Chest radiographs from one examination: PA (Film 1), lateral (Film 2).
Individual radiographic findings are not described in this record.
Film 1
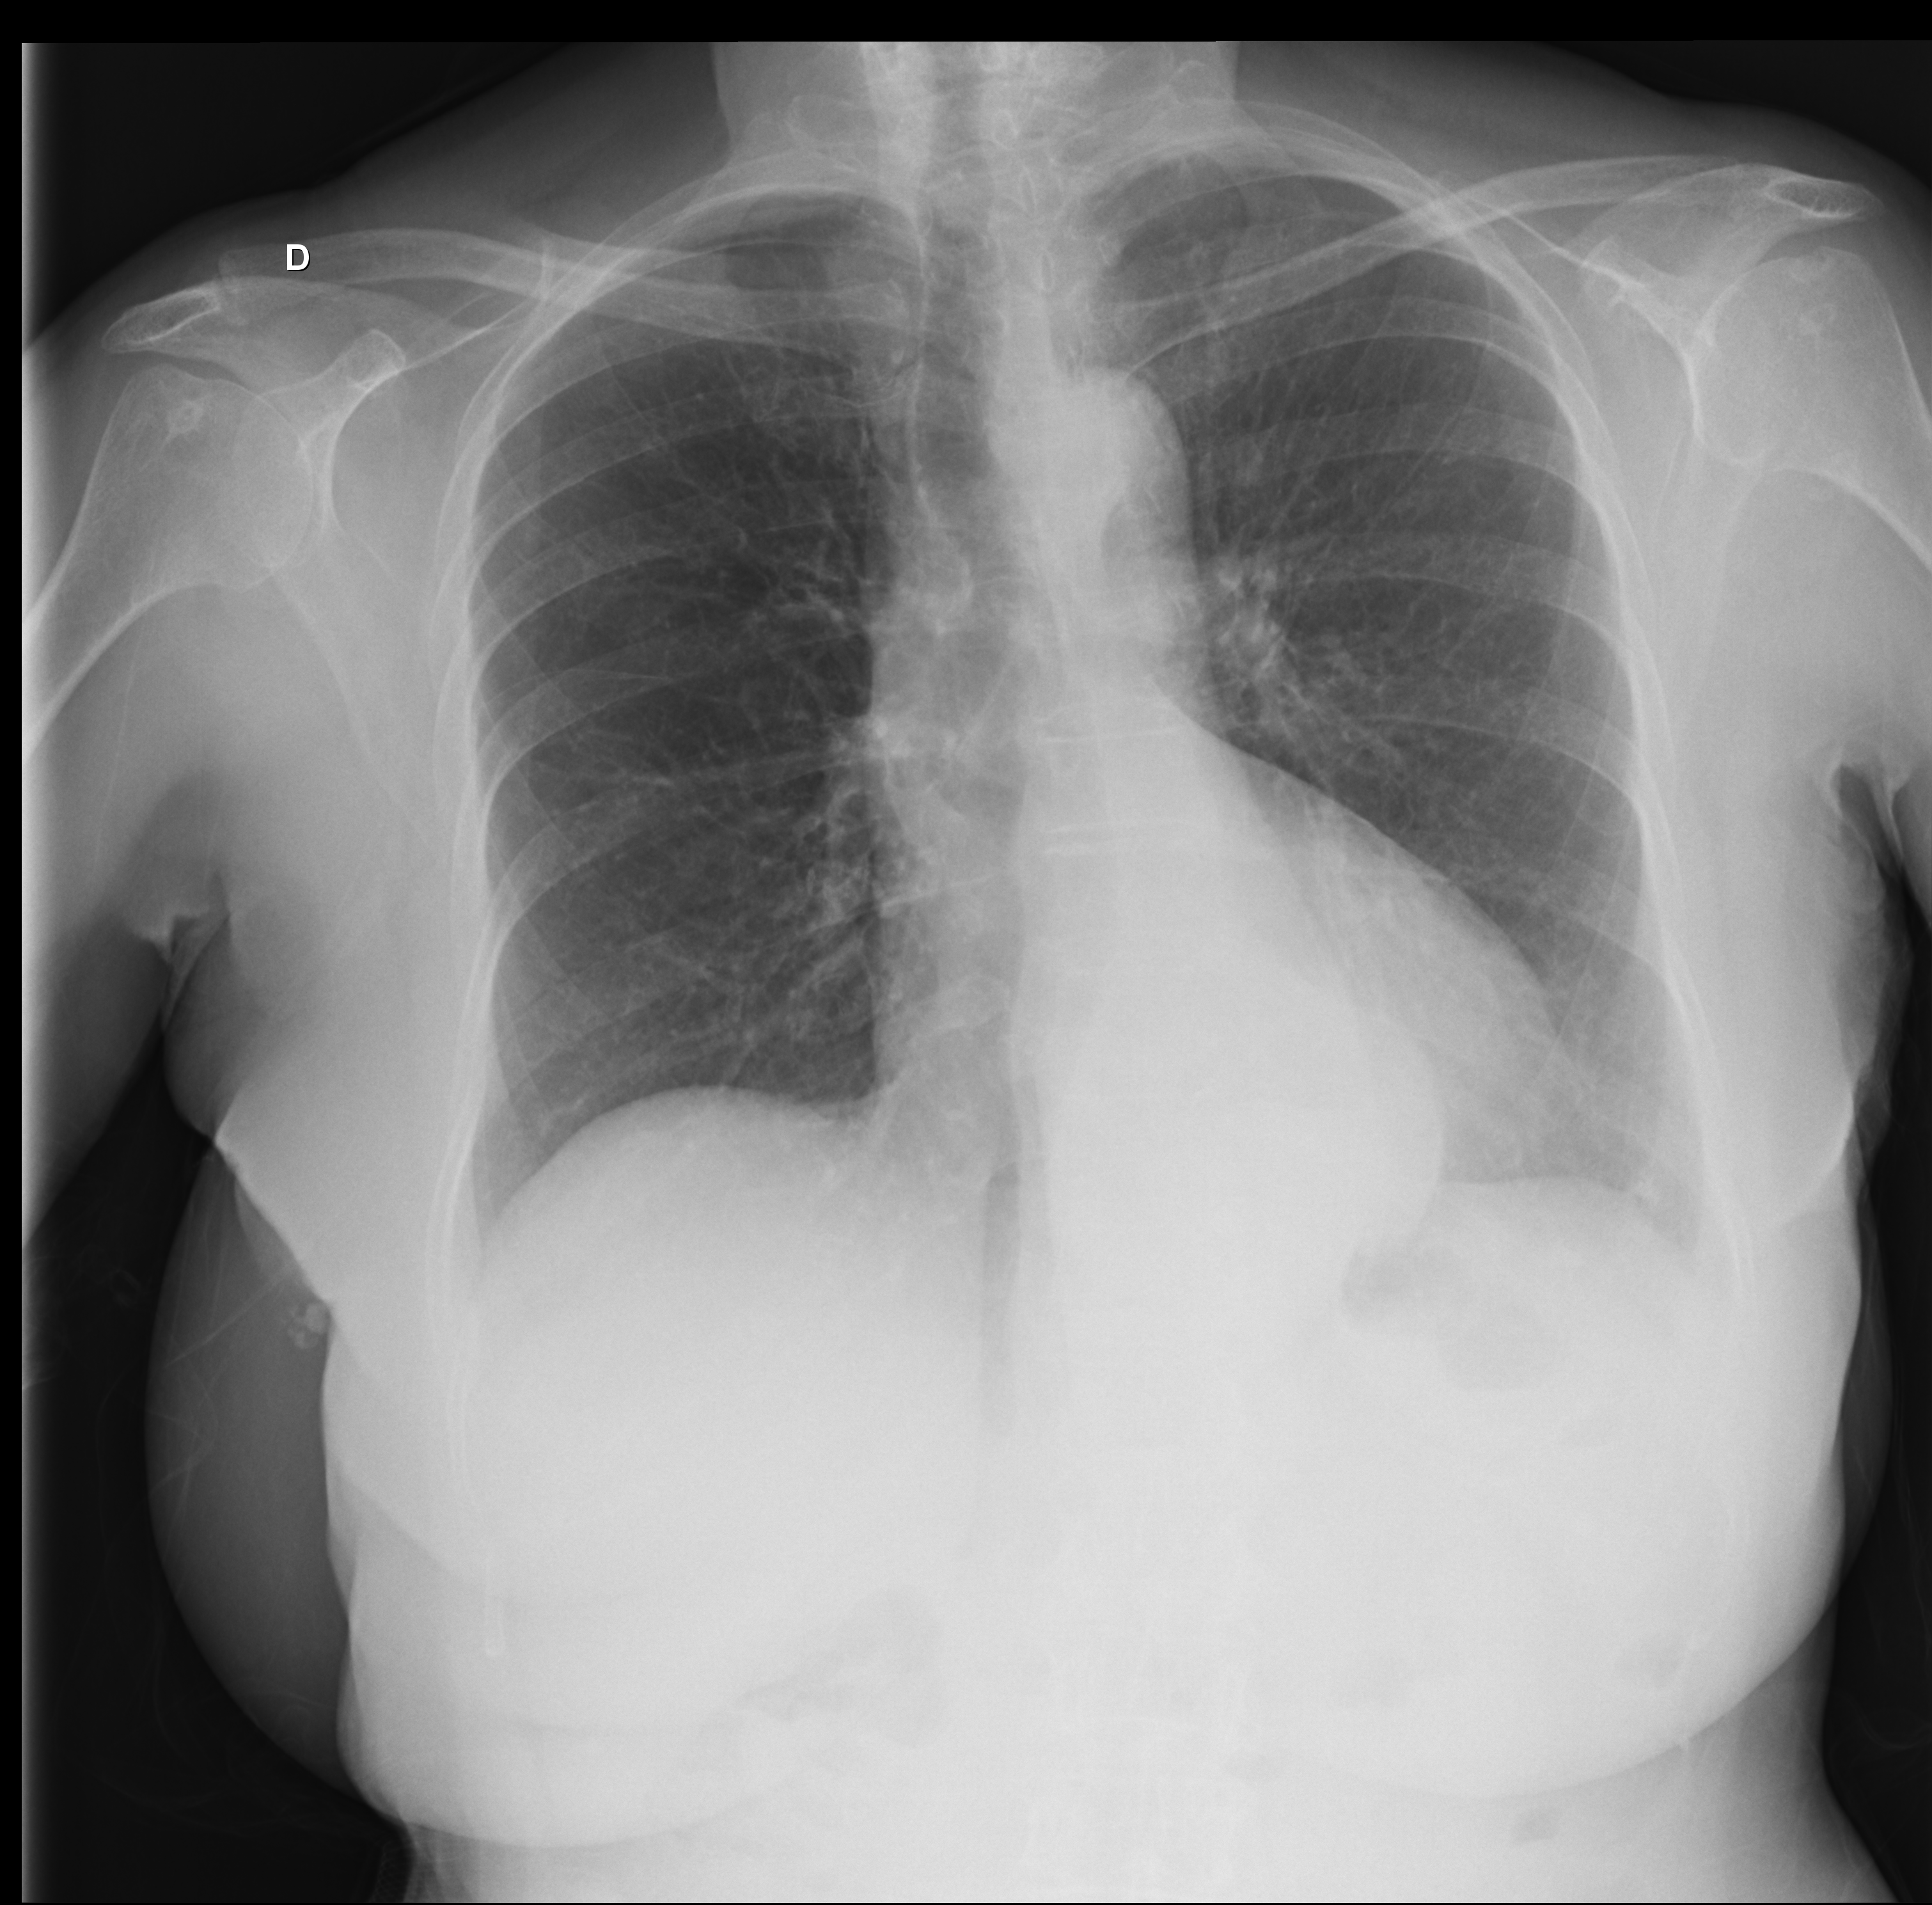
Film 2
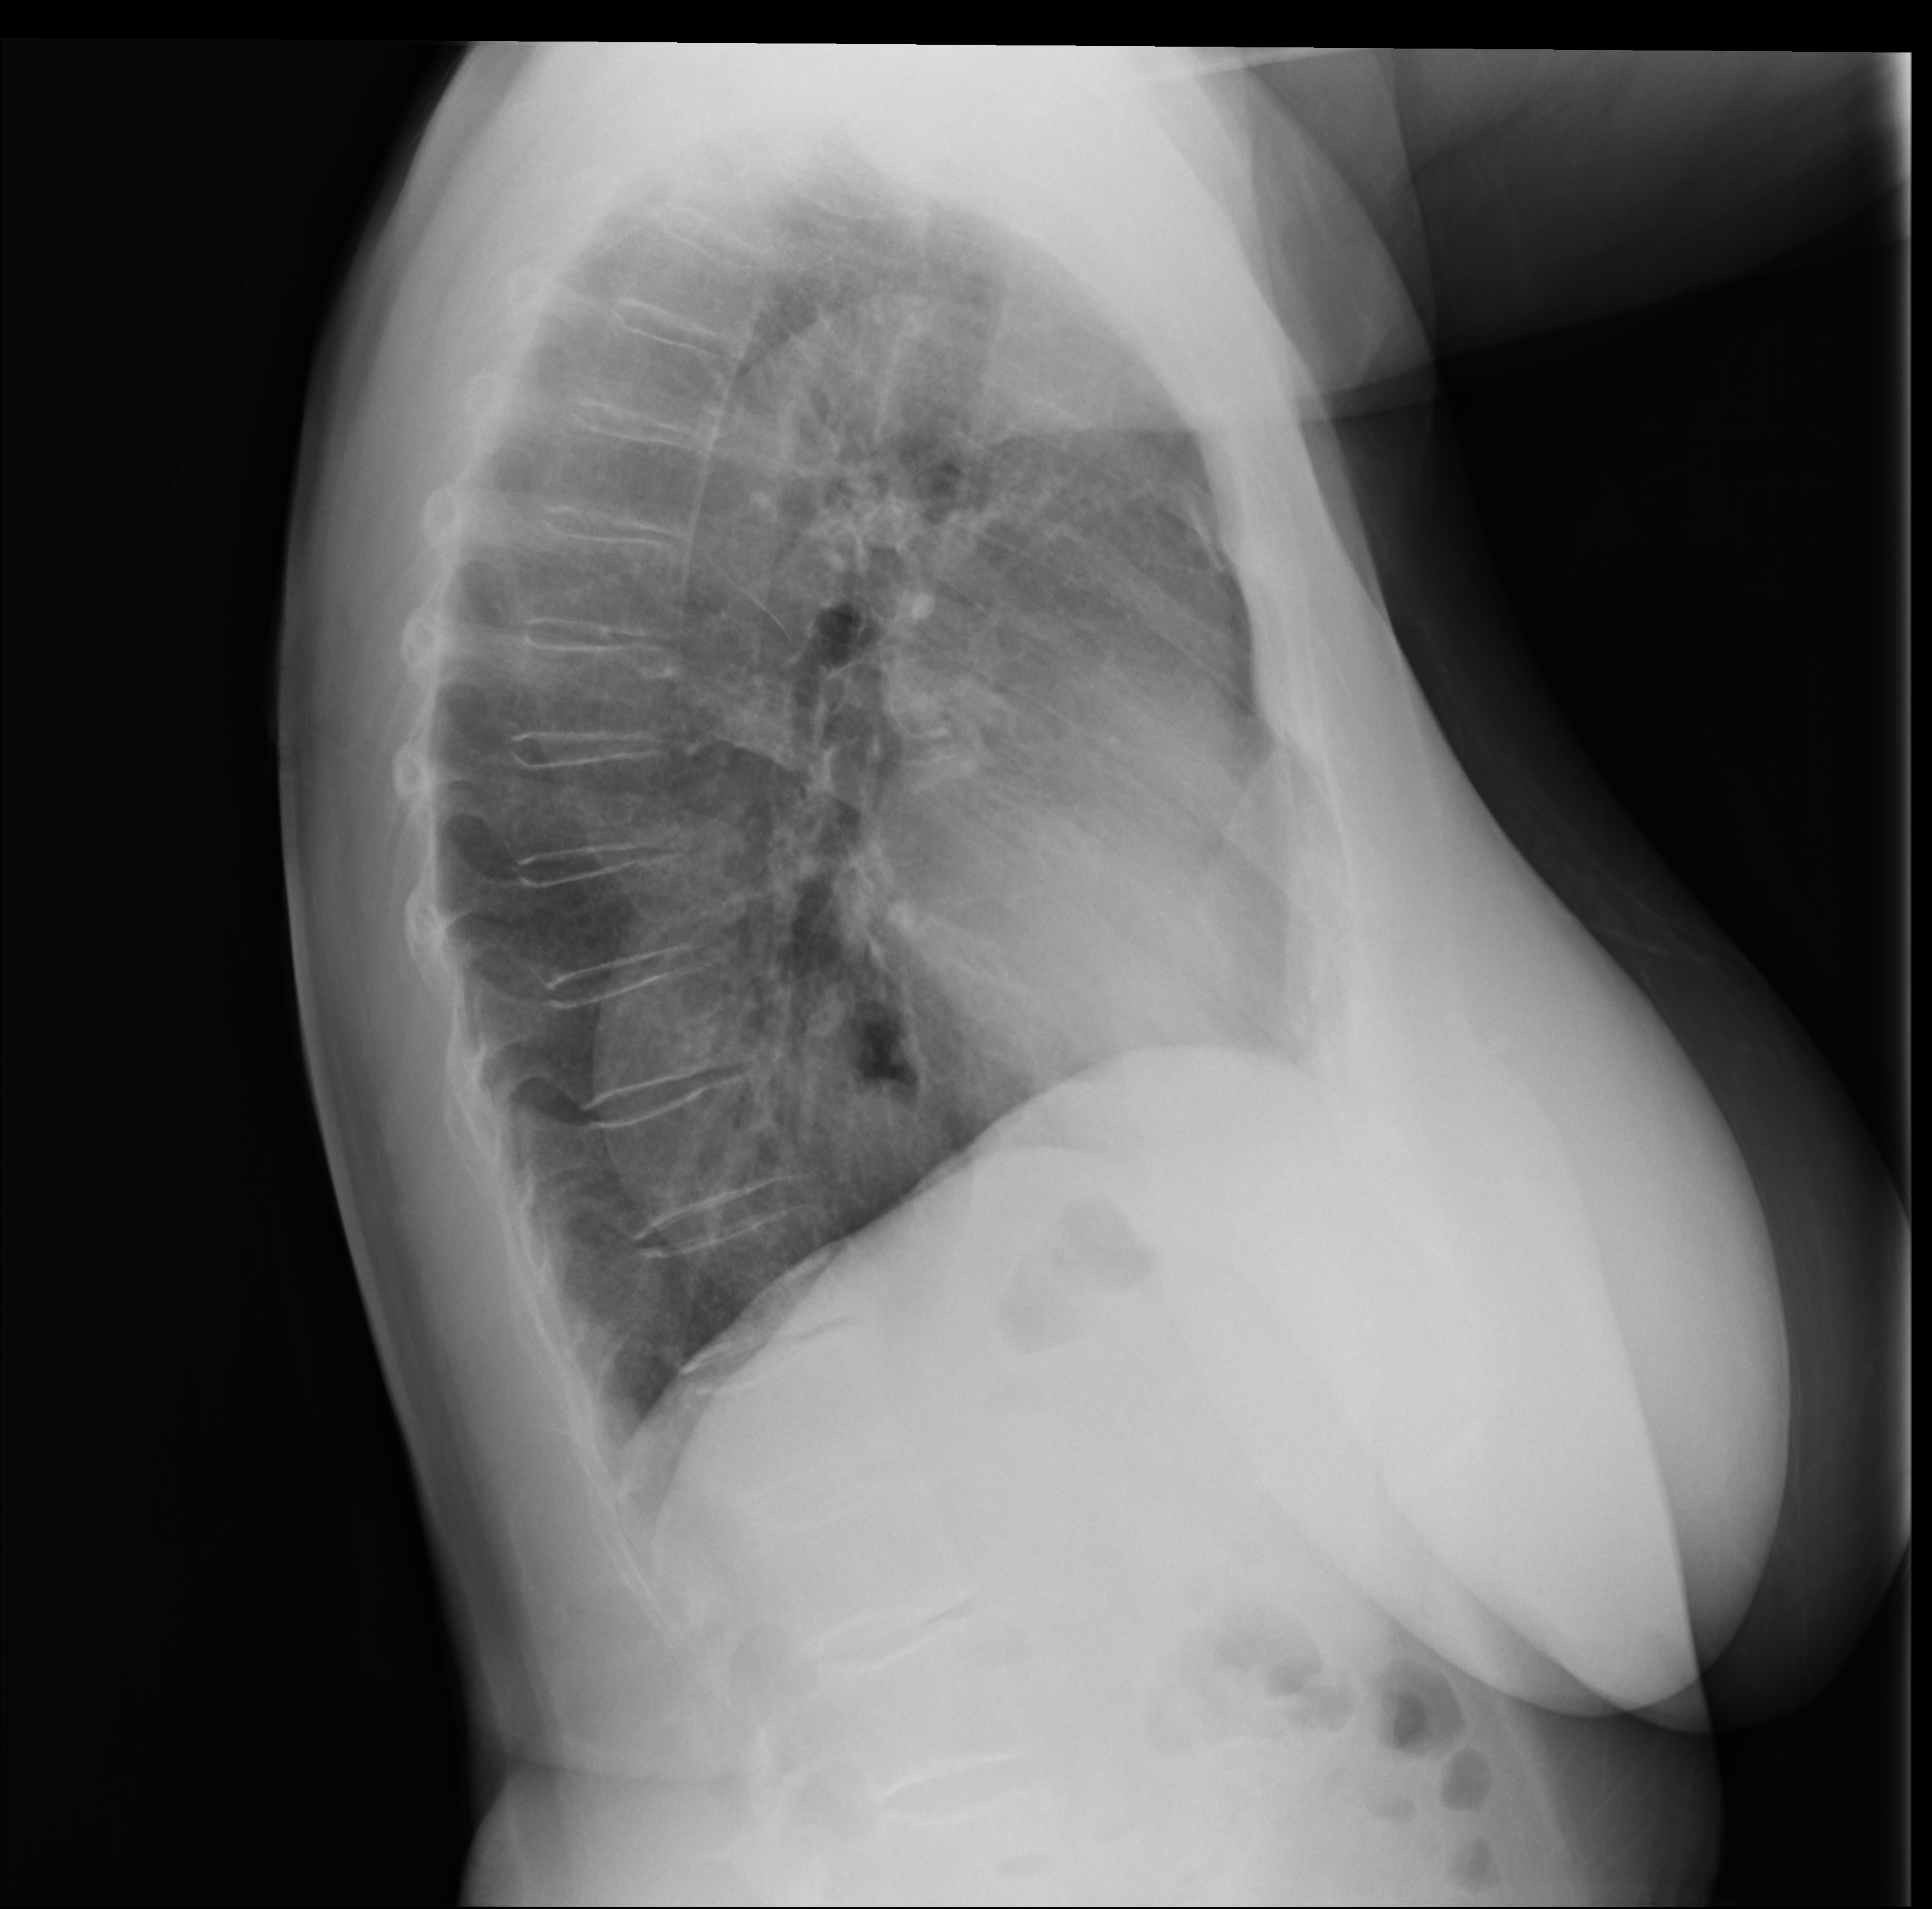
COVID-19 swab: negative (virus not detected)
Recorded assessment: no apparent lung abnormality